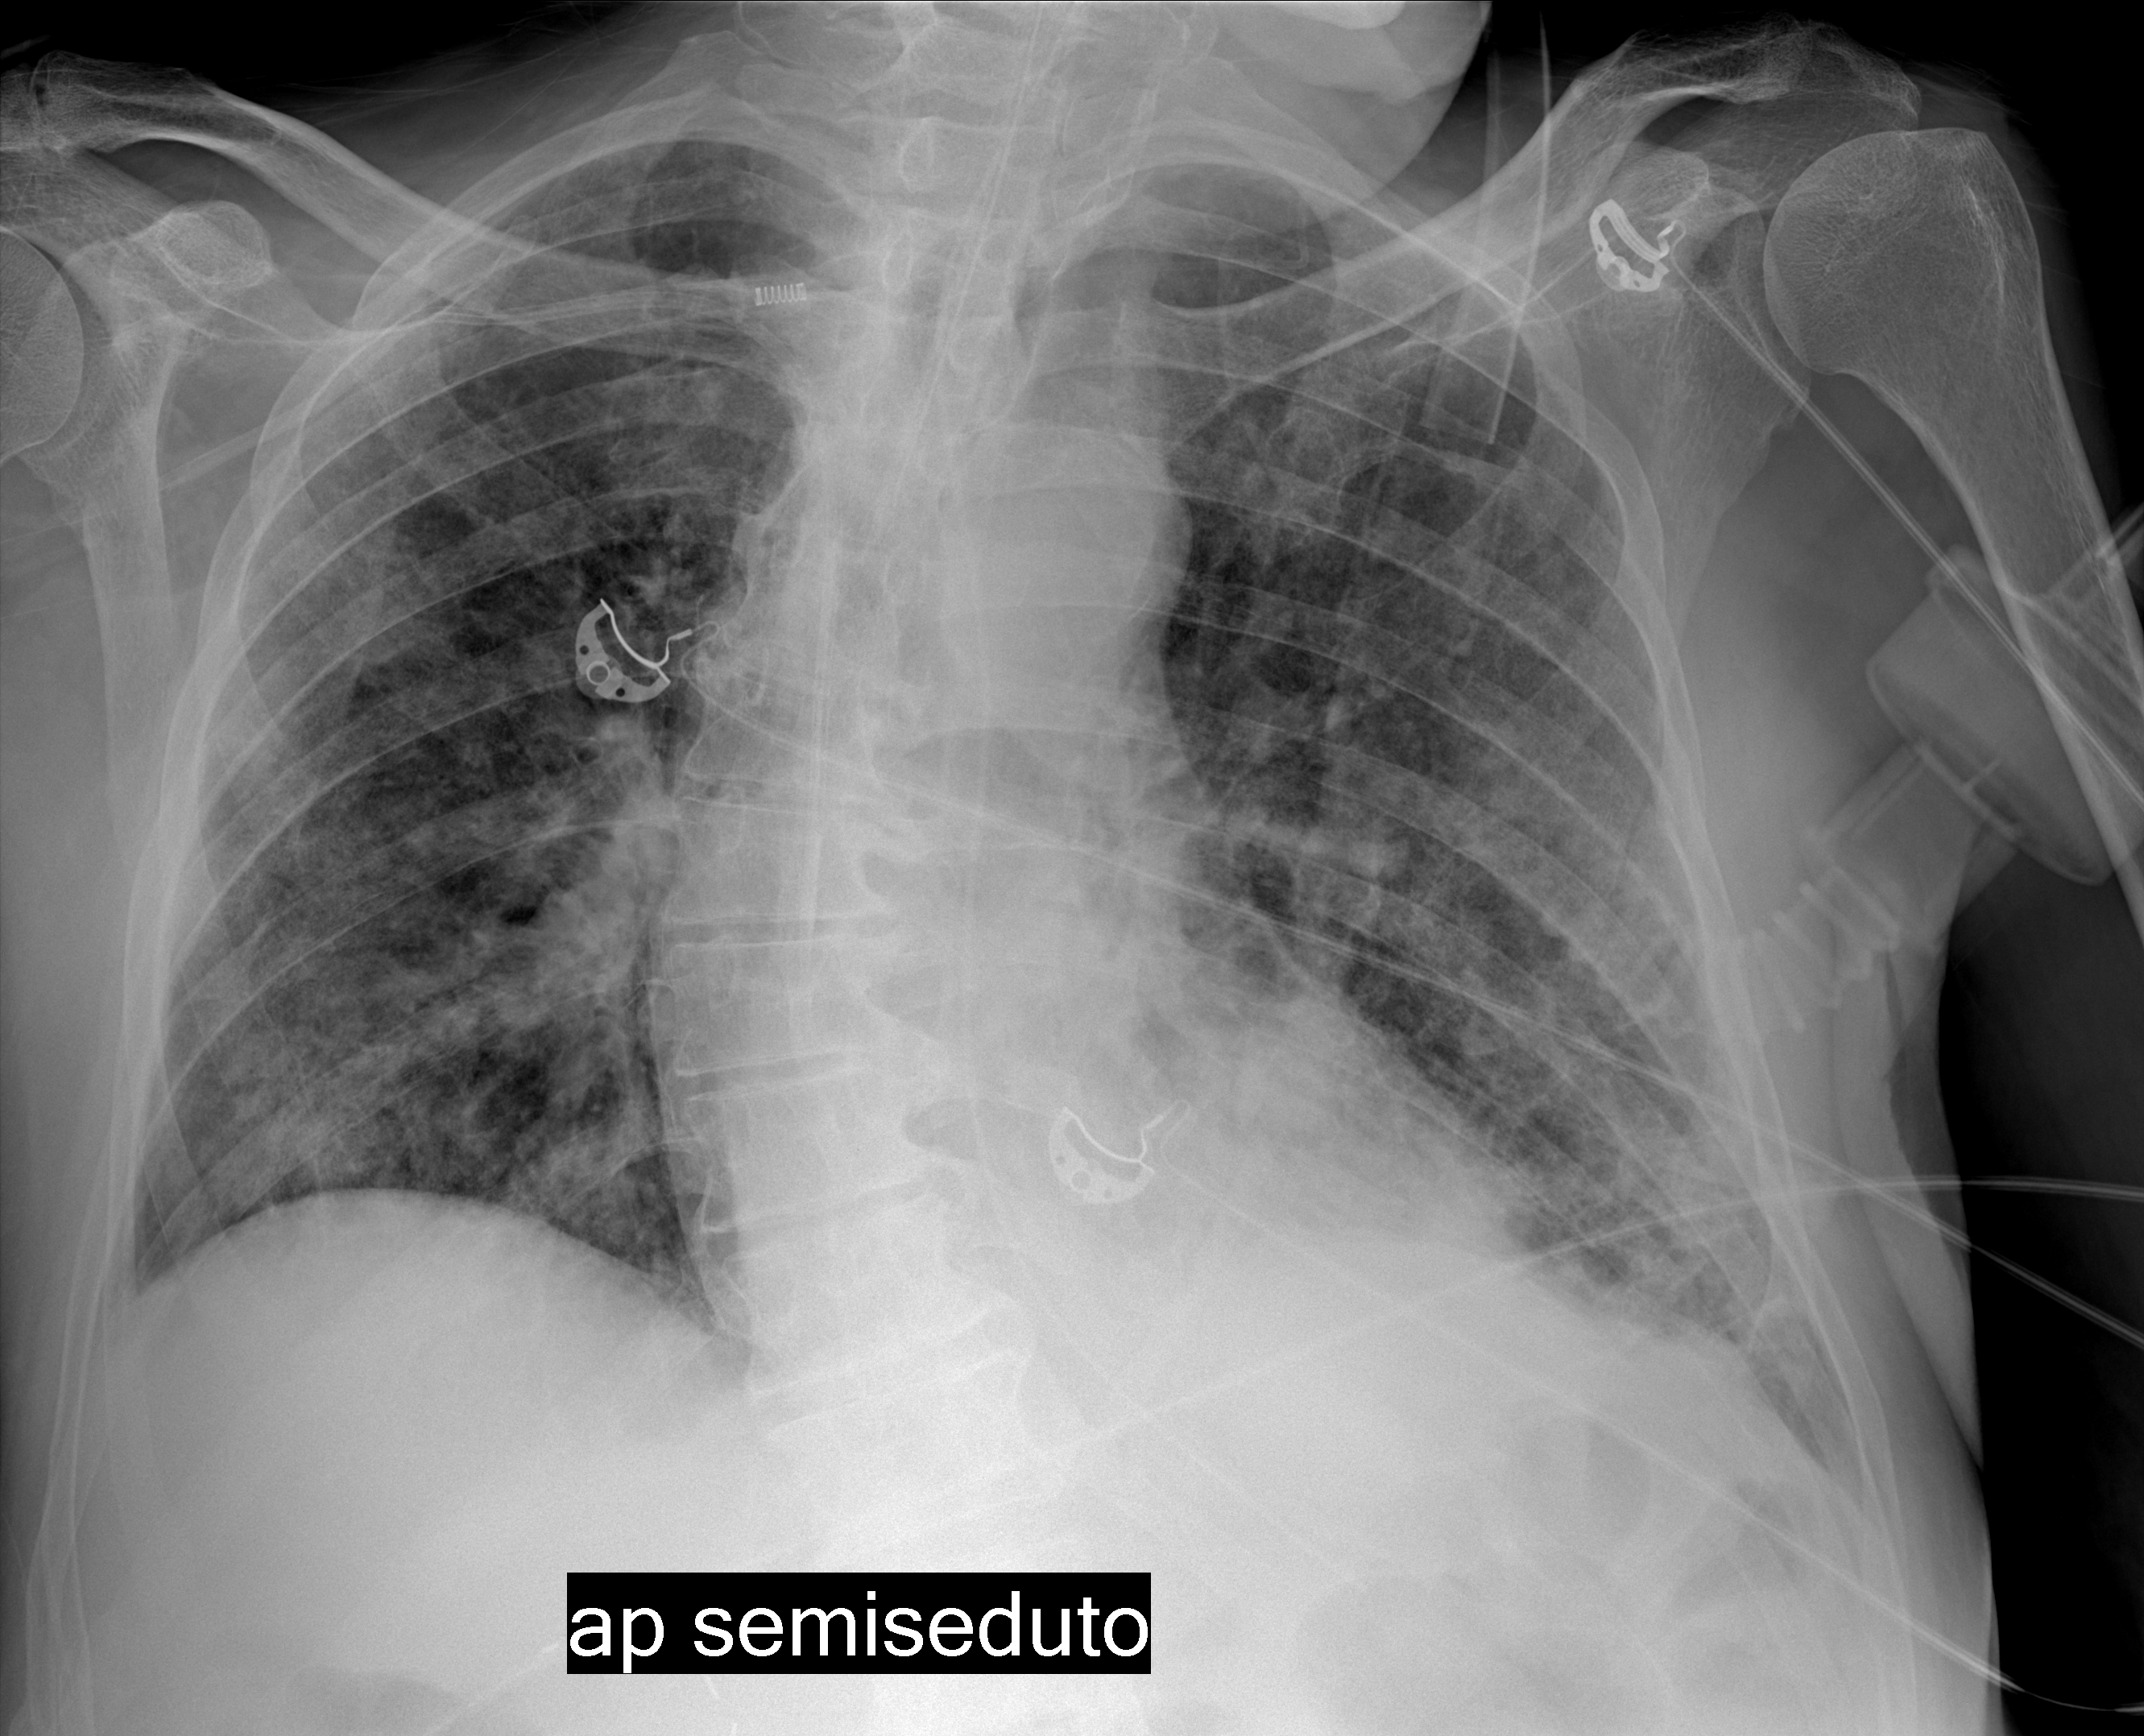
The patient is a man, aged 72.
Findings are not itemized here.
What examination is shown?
Radiograph of the thorax, AP (anteroposterior) projection.
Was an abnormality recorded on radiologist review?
Yes. Radiologists recorded an abnormal finding.
Laboratory testing of a nasopharyngeal swab was positive for SARS-CoV-2.